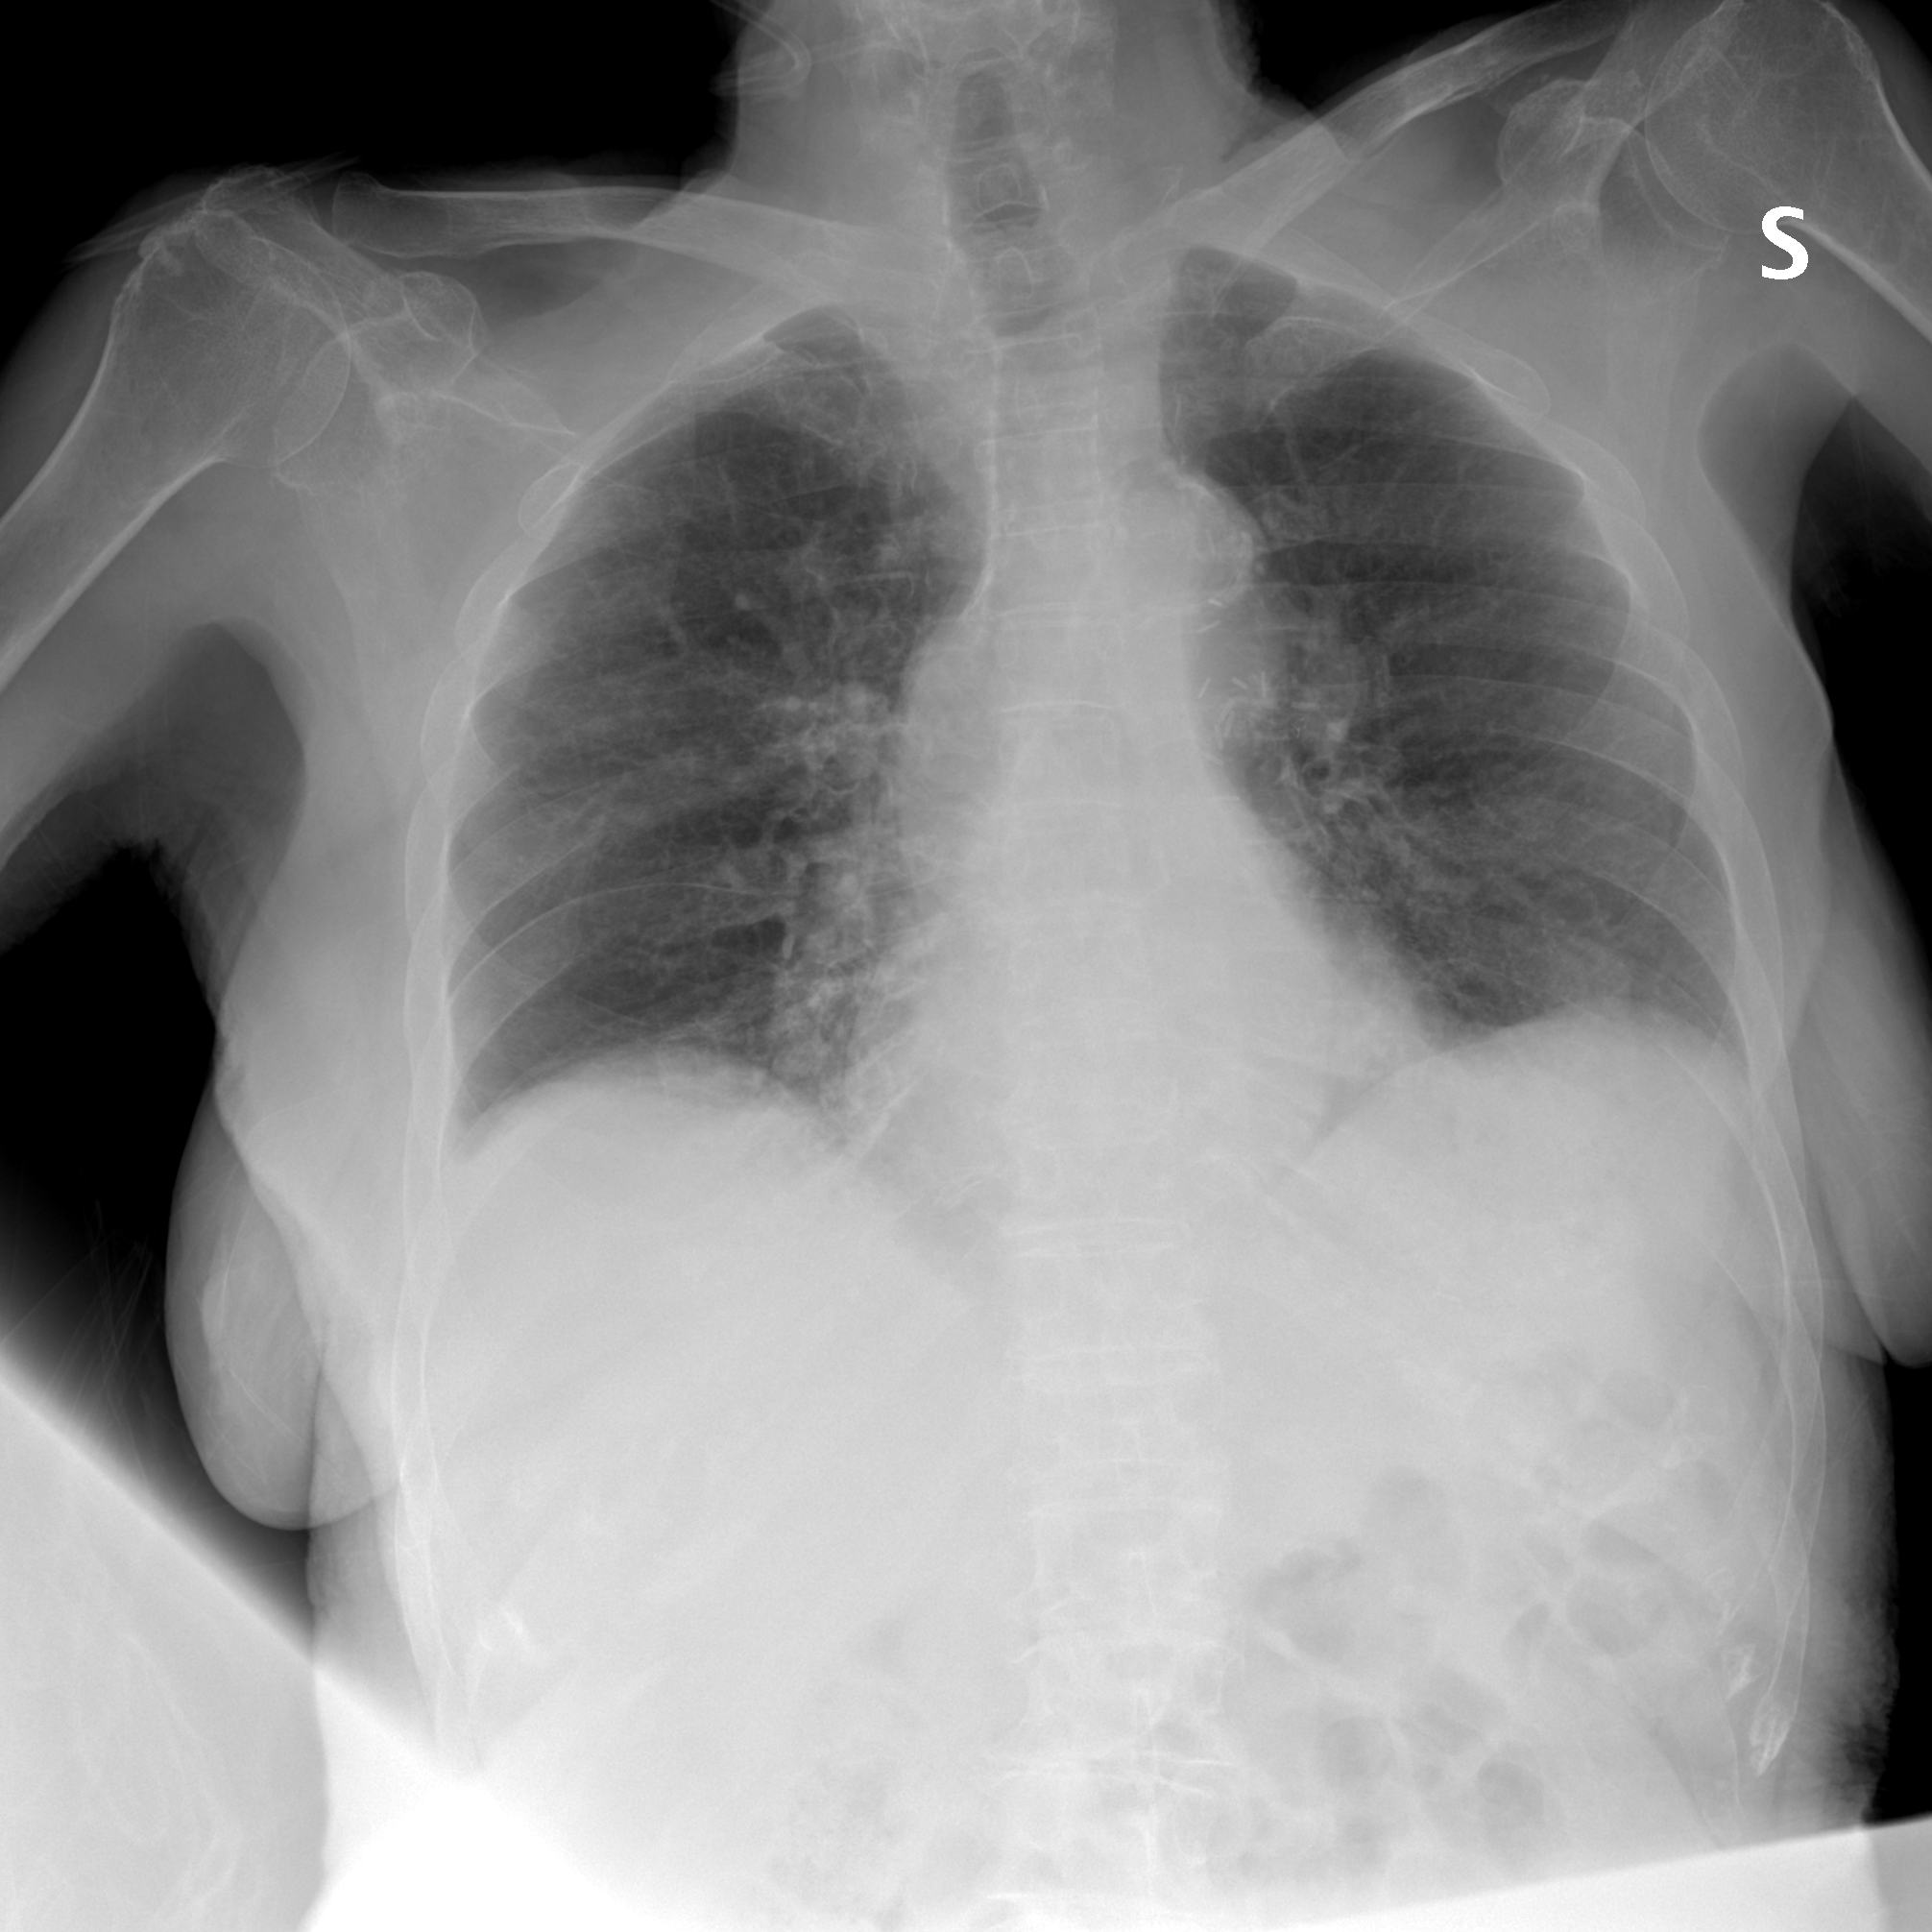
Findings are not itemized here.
Chest X-ray, AP (anteroposterior) projection.
COVID-19 swab result:
Positive.